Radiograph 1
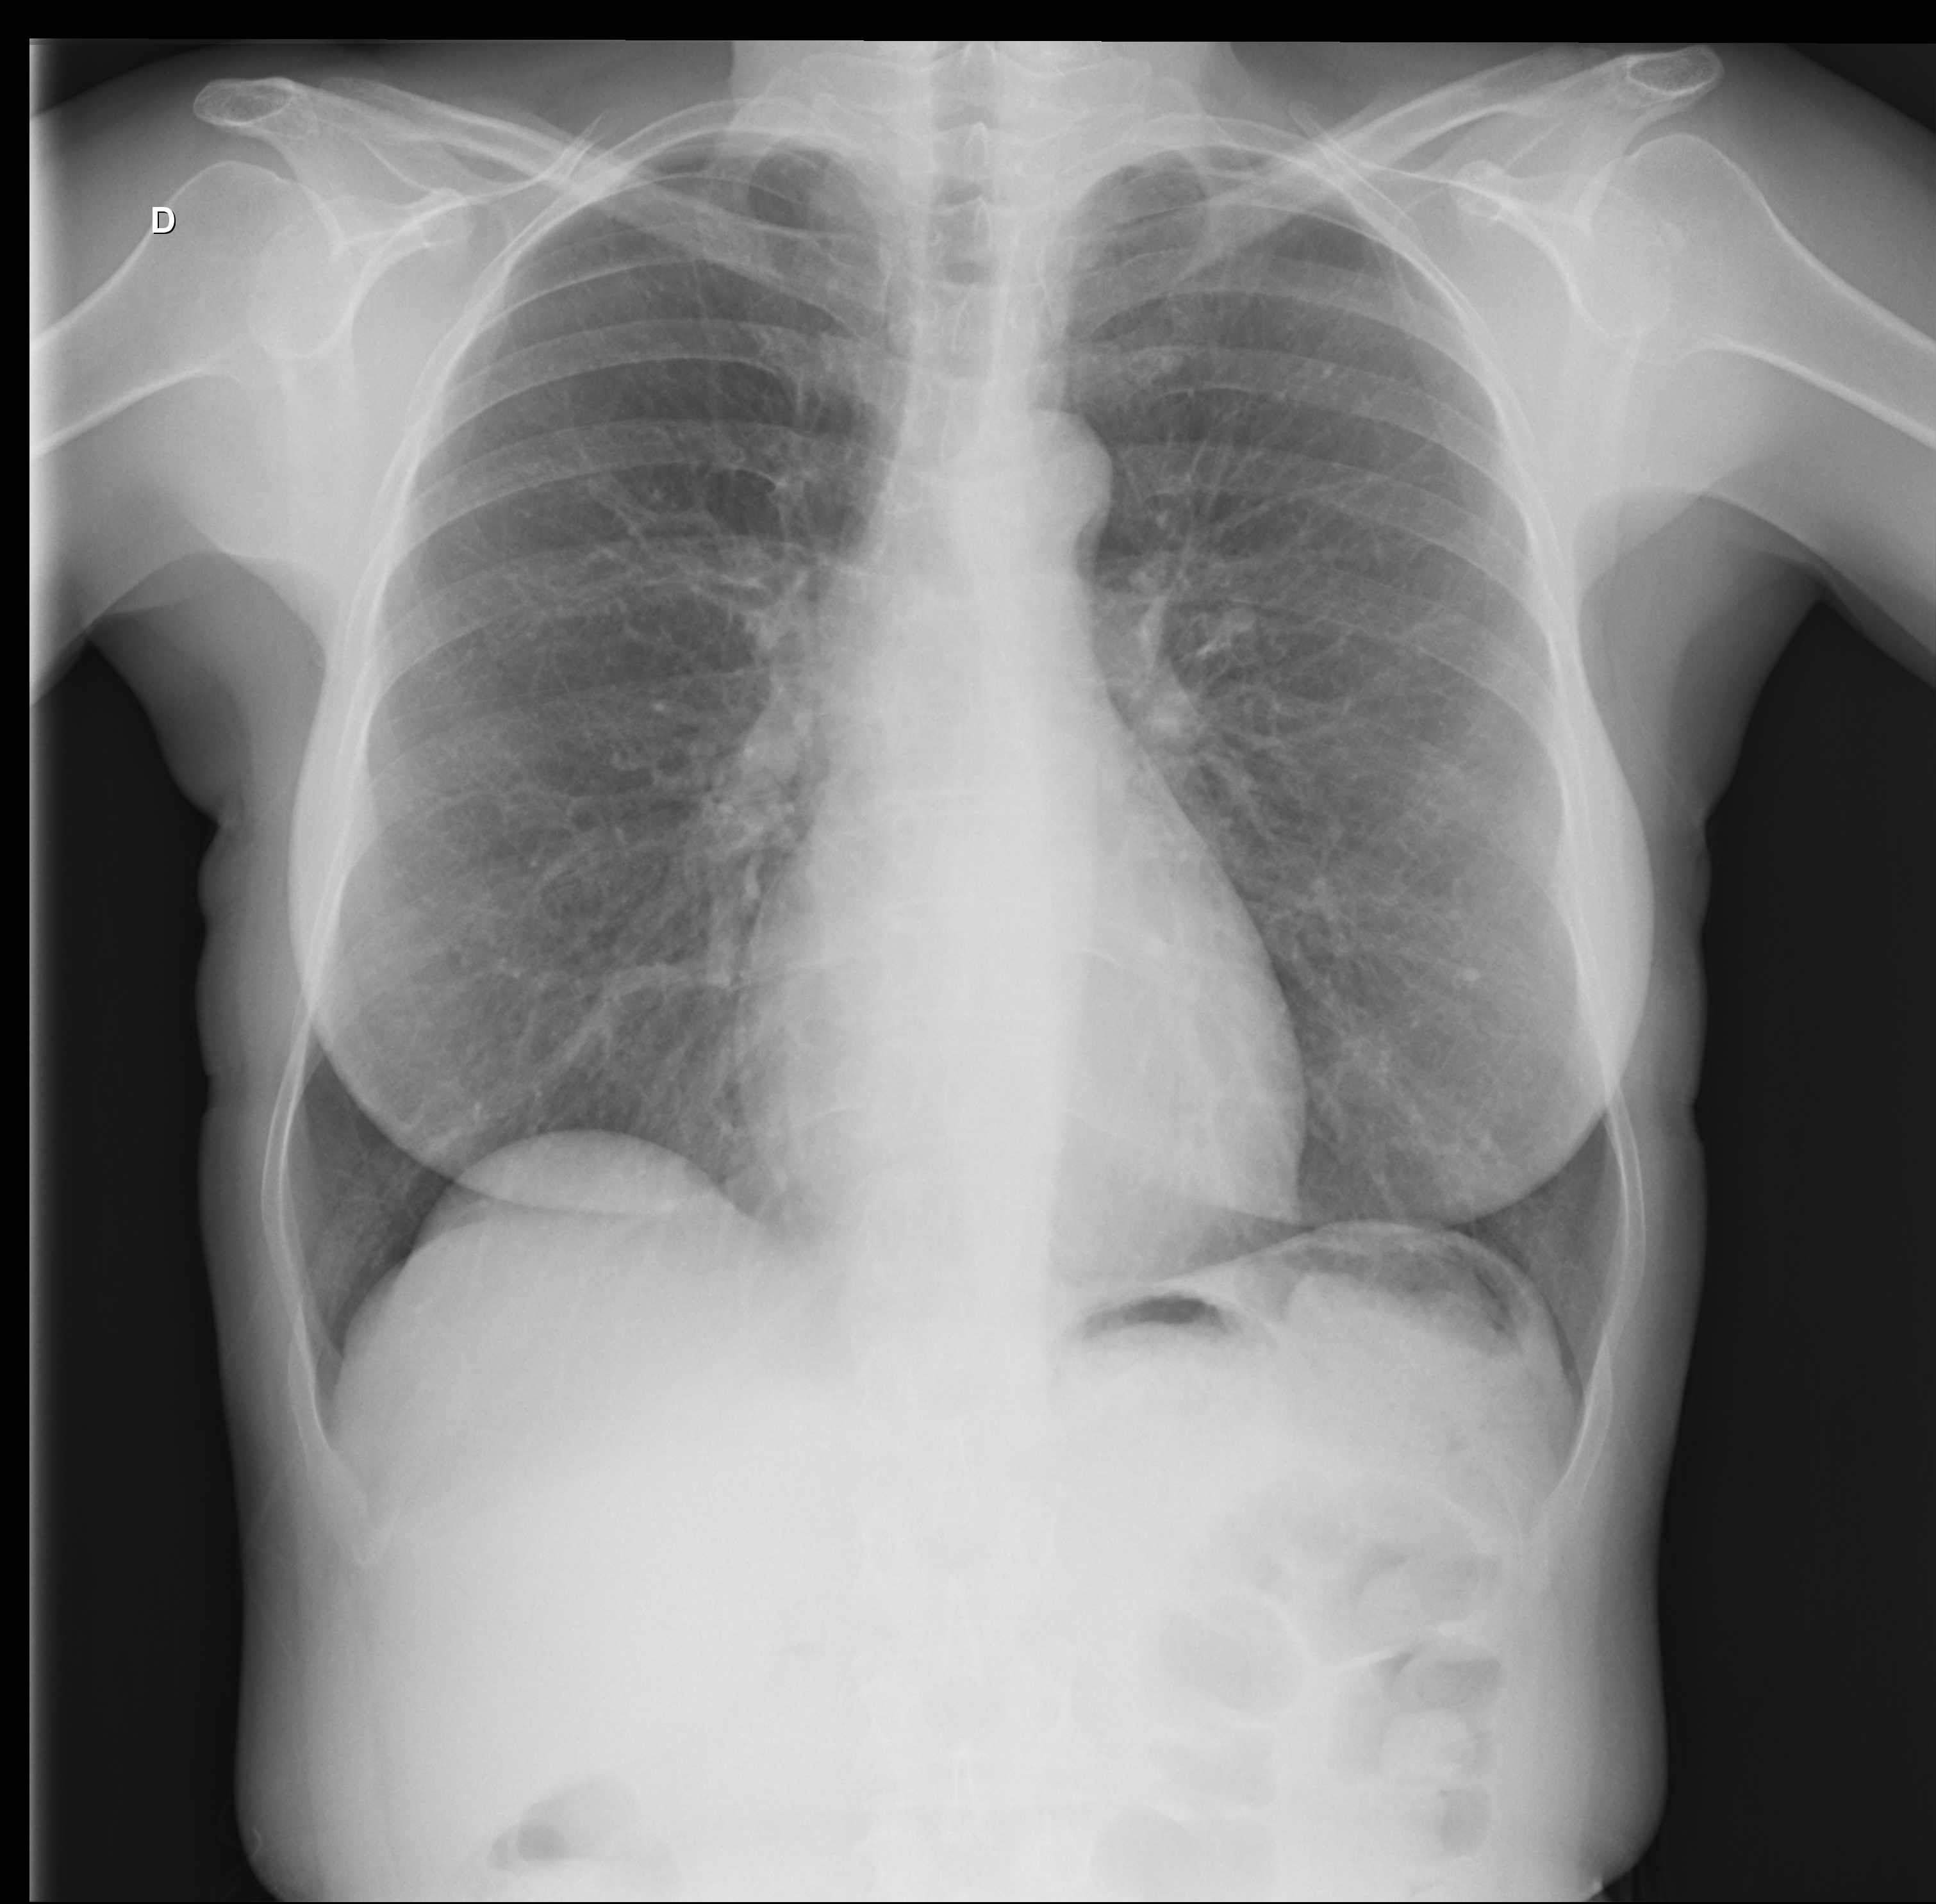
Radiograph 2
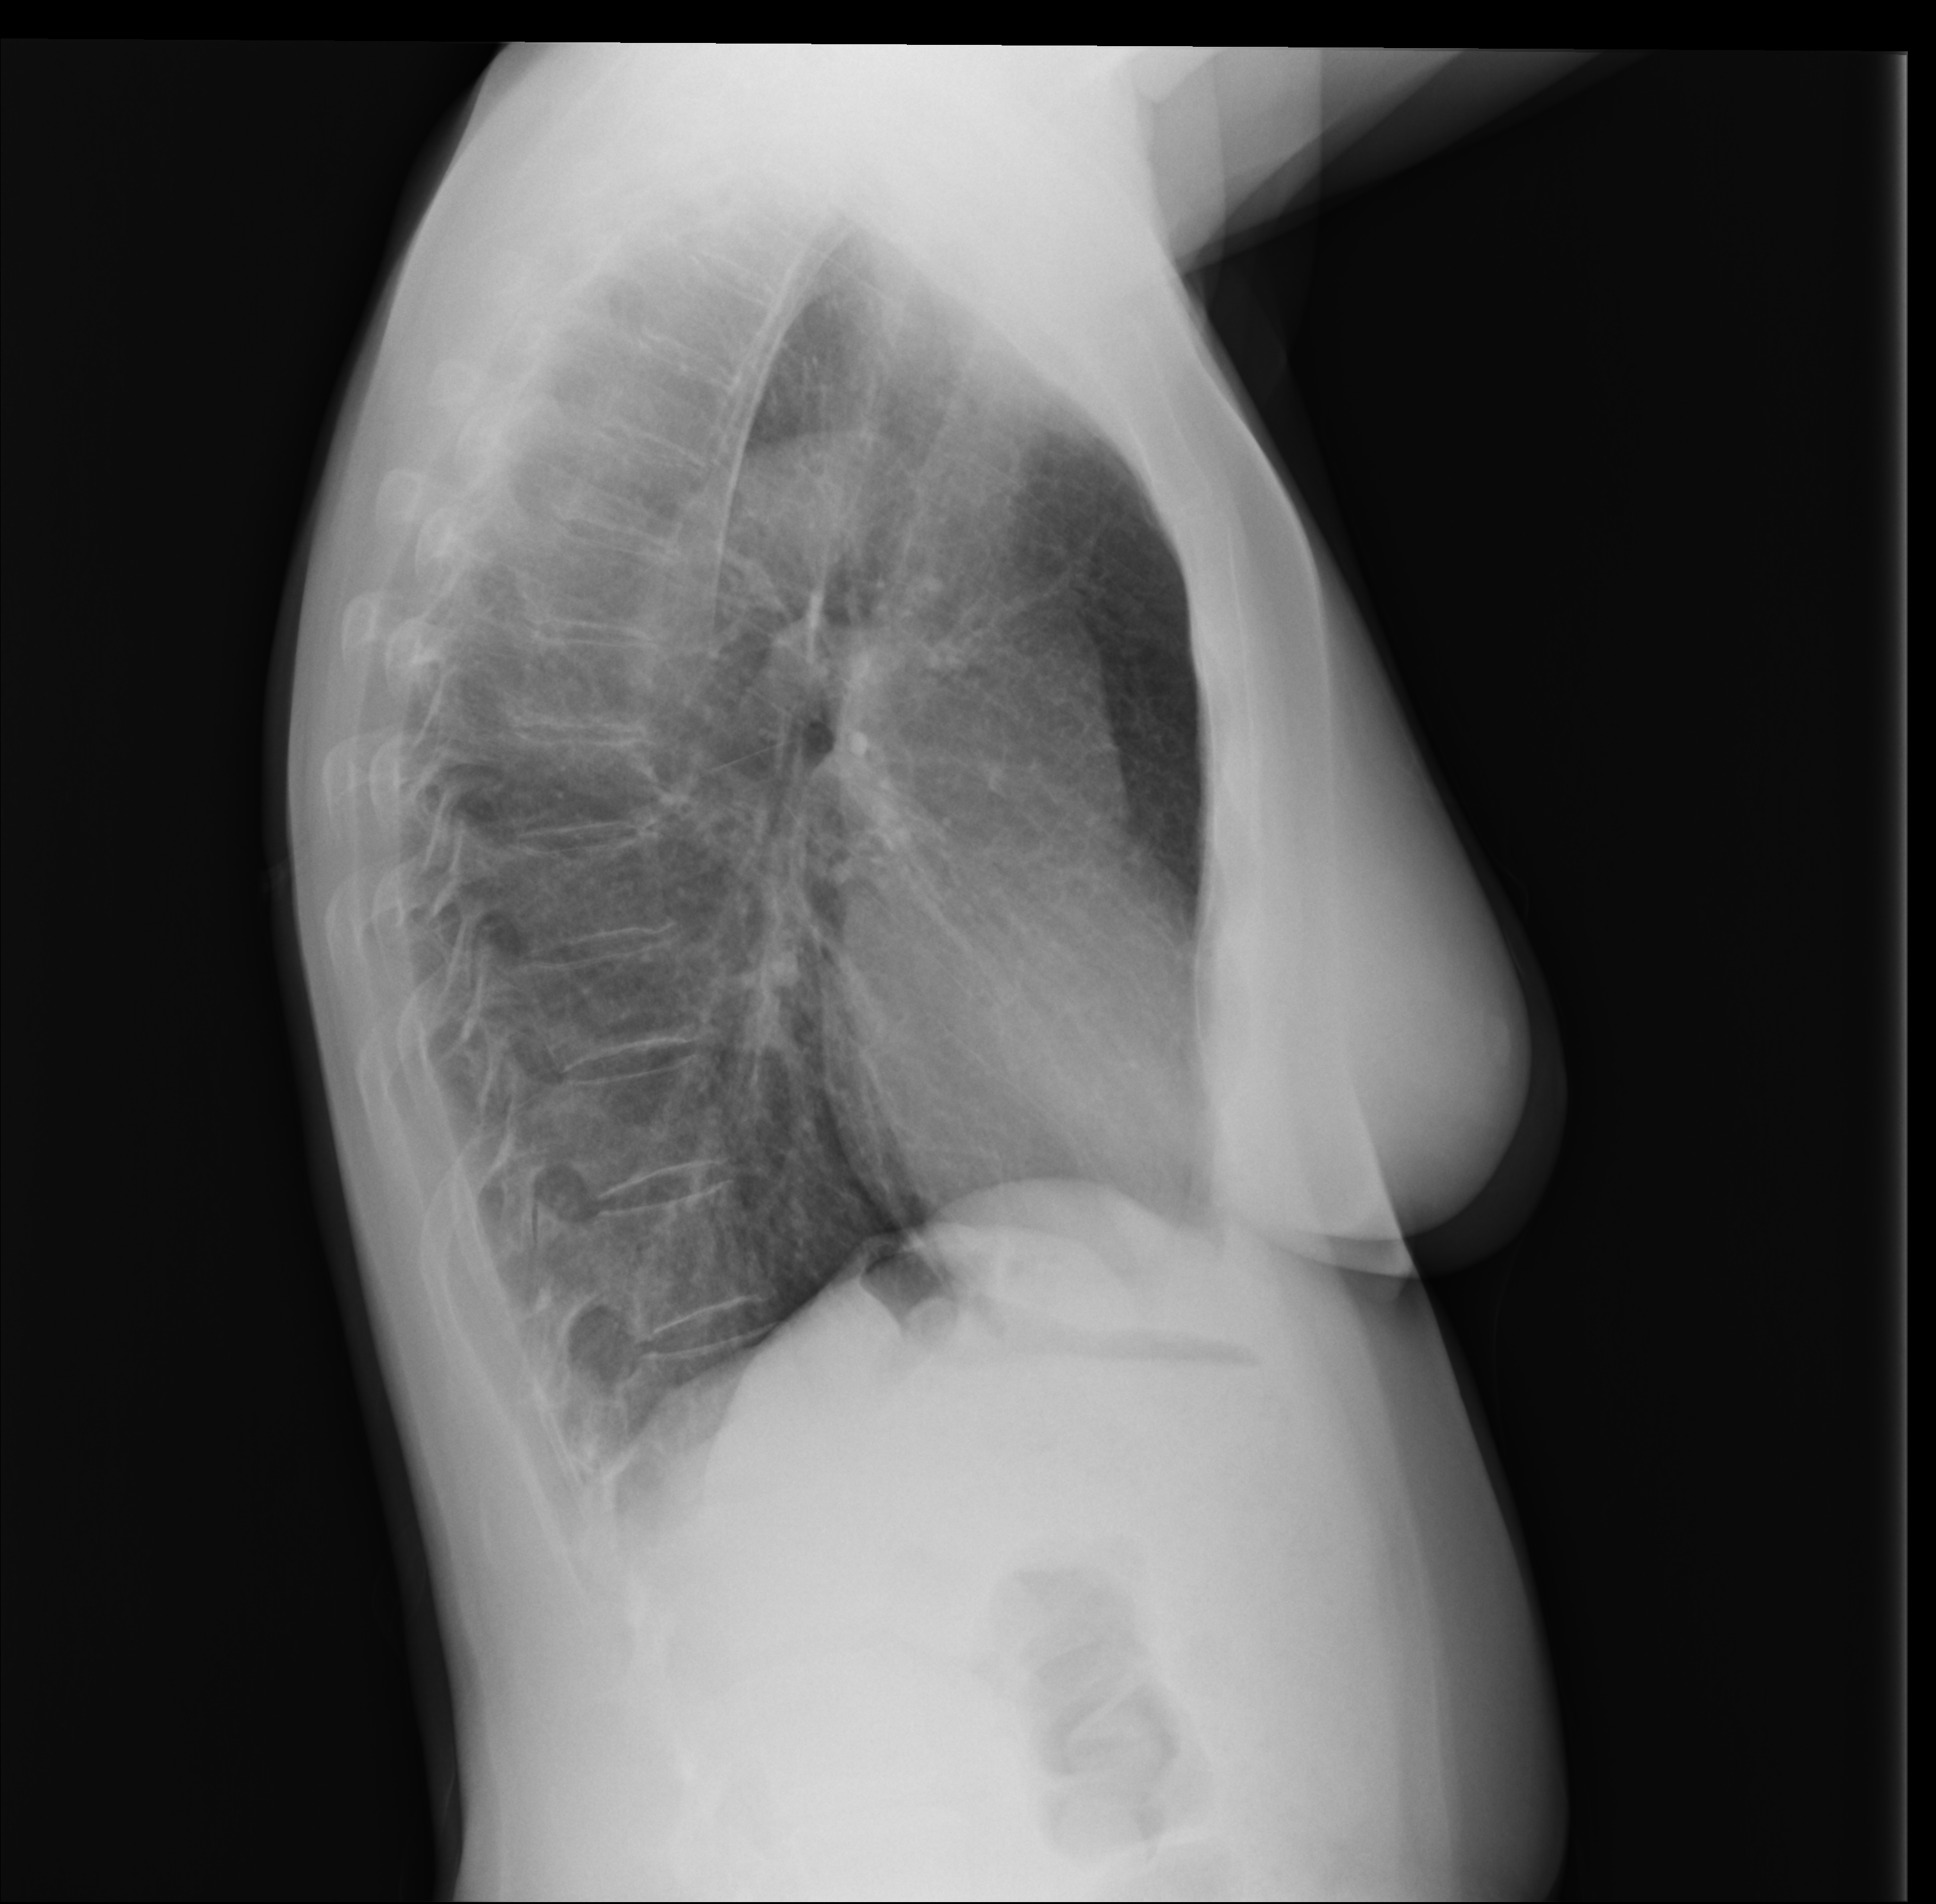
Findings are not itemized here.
Examination: CXR
Projection: PA (Radiograph 1), lateral (Radiograph 2)
COVID-19 swab: negative
Recorded assessment: no apparent lung abnormality